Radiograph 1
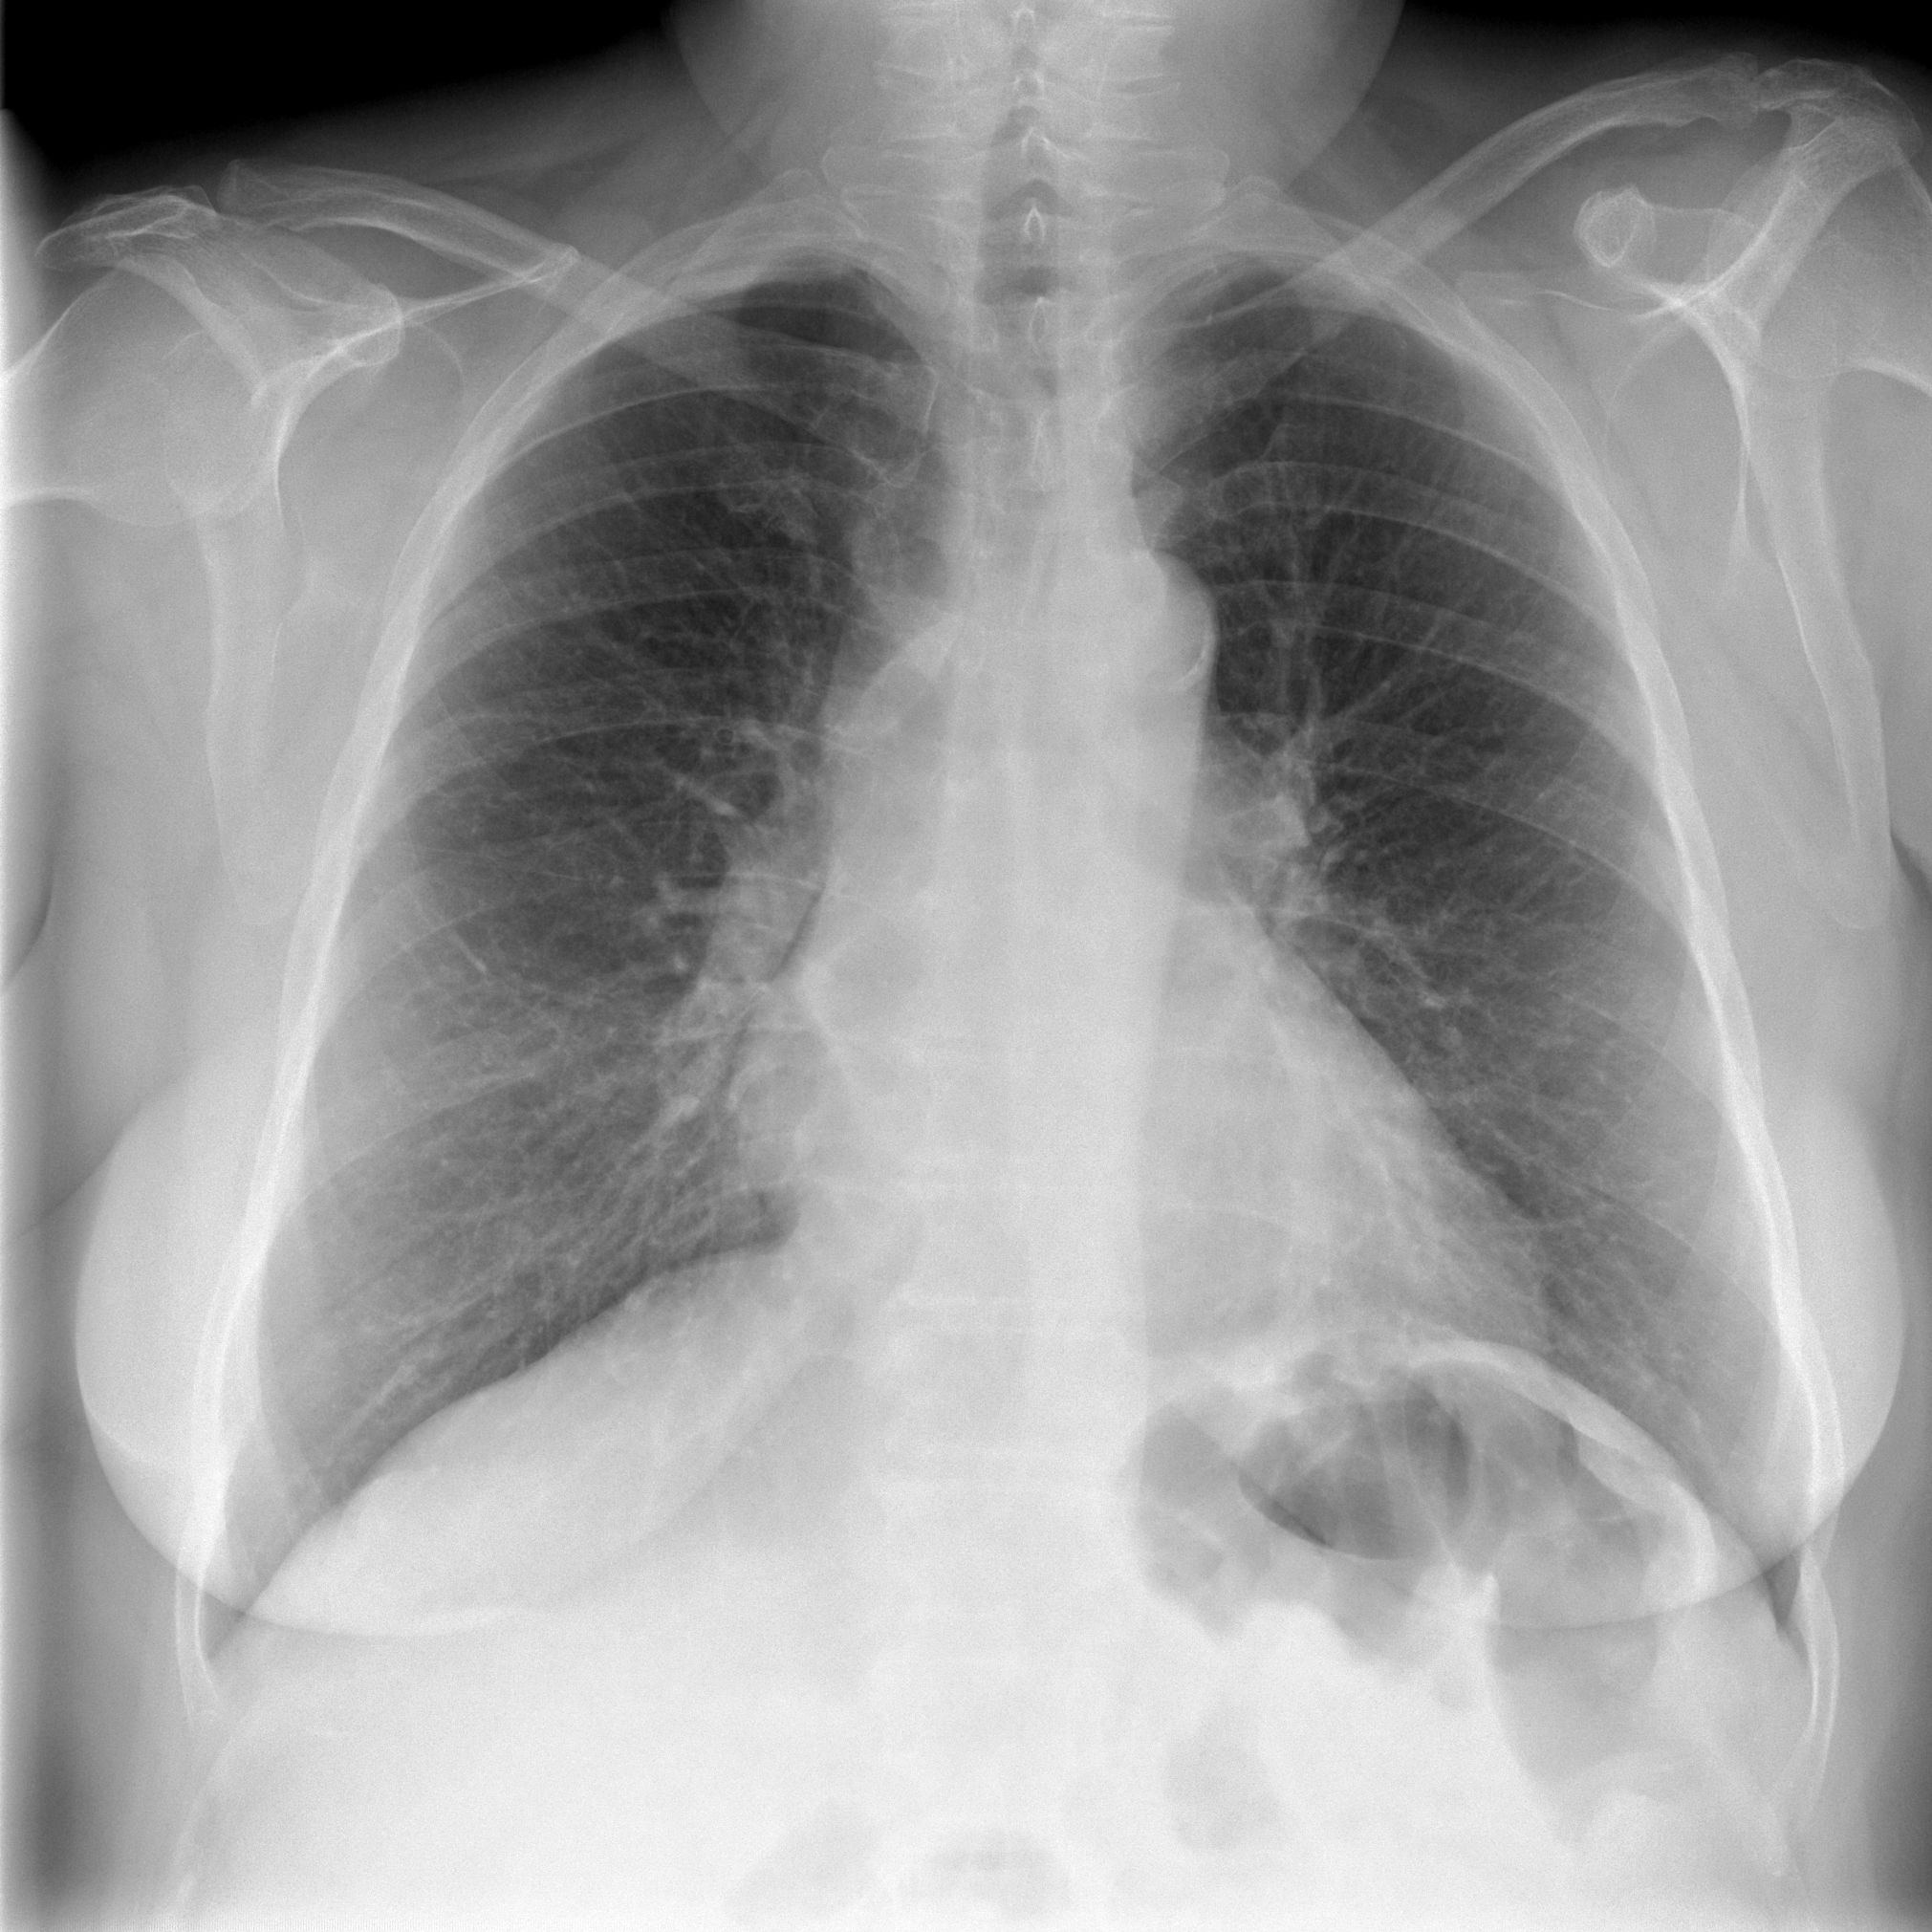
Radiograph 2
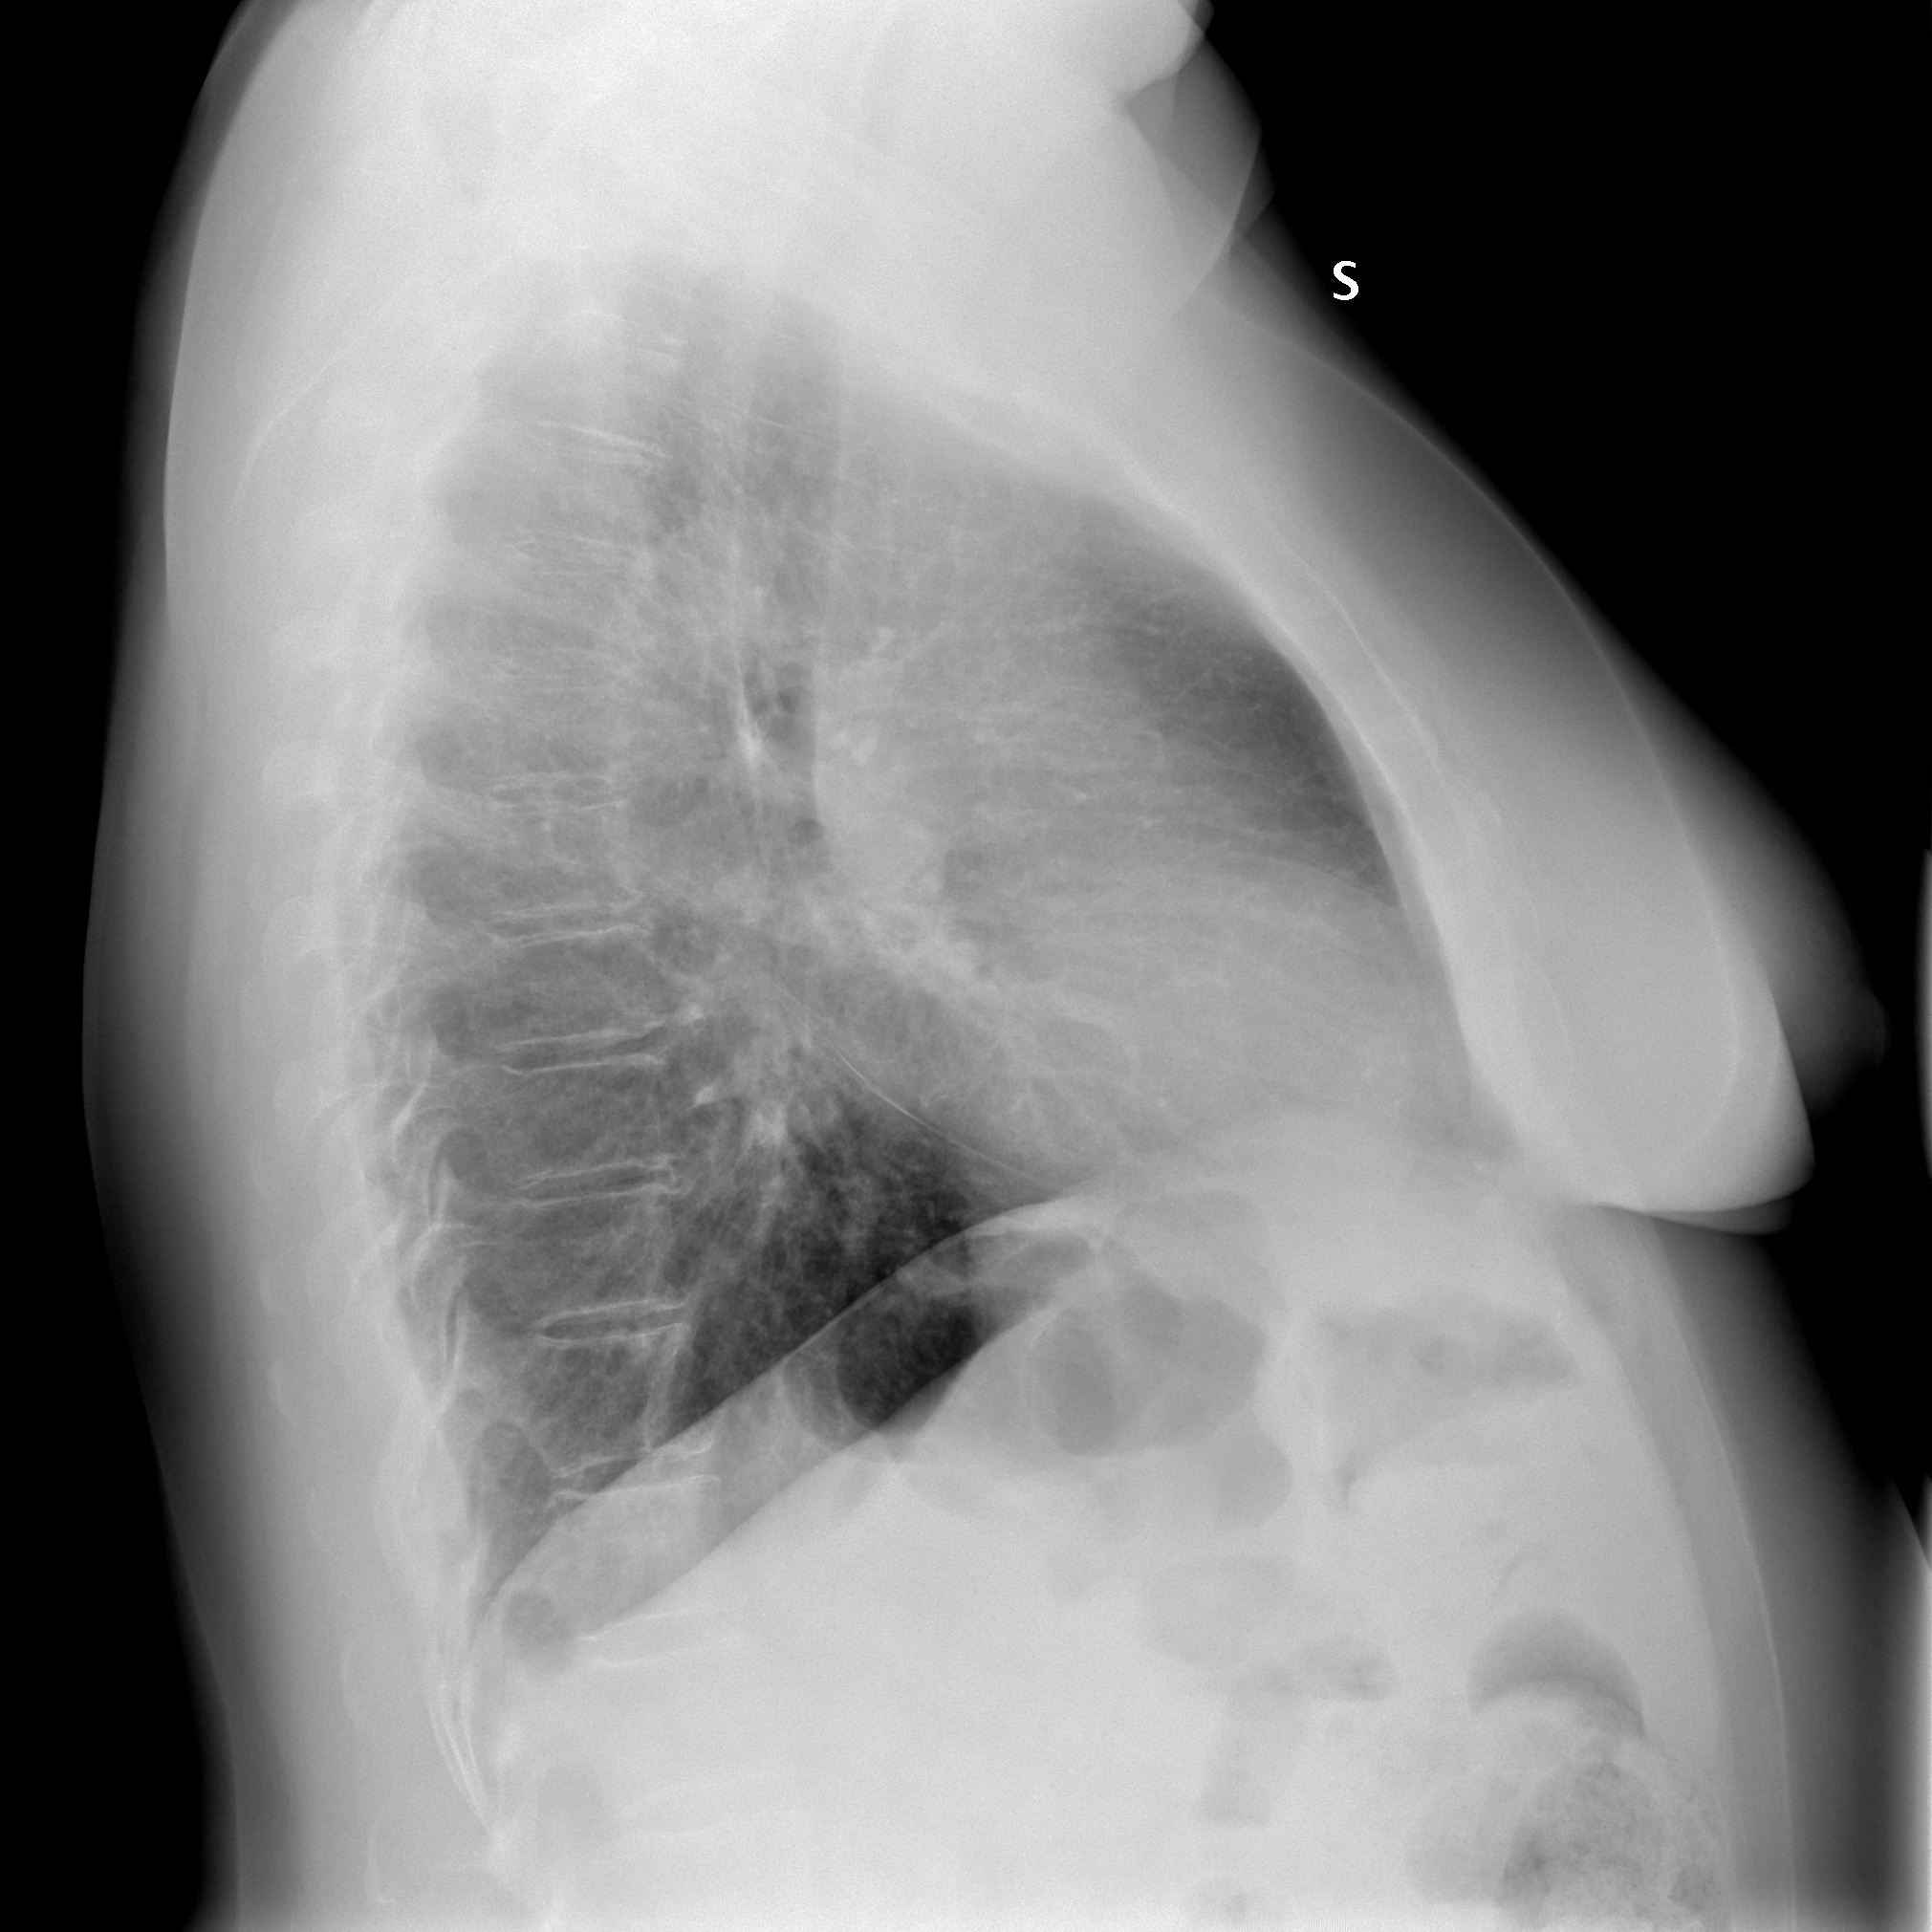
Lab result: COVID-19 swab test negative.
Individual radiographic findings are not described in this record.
Chest X-ray, two images: PA (Radiograph 1), lateral (Radiograph 2).
No apparent lung abnormality was recorded.